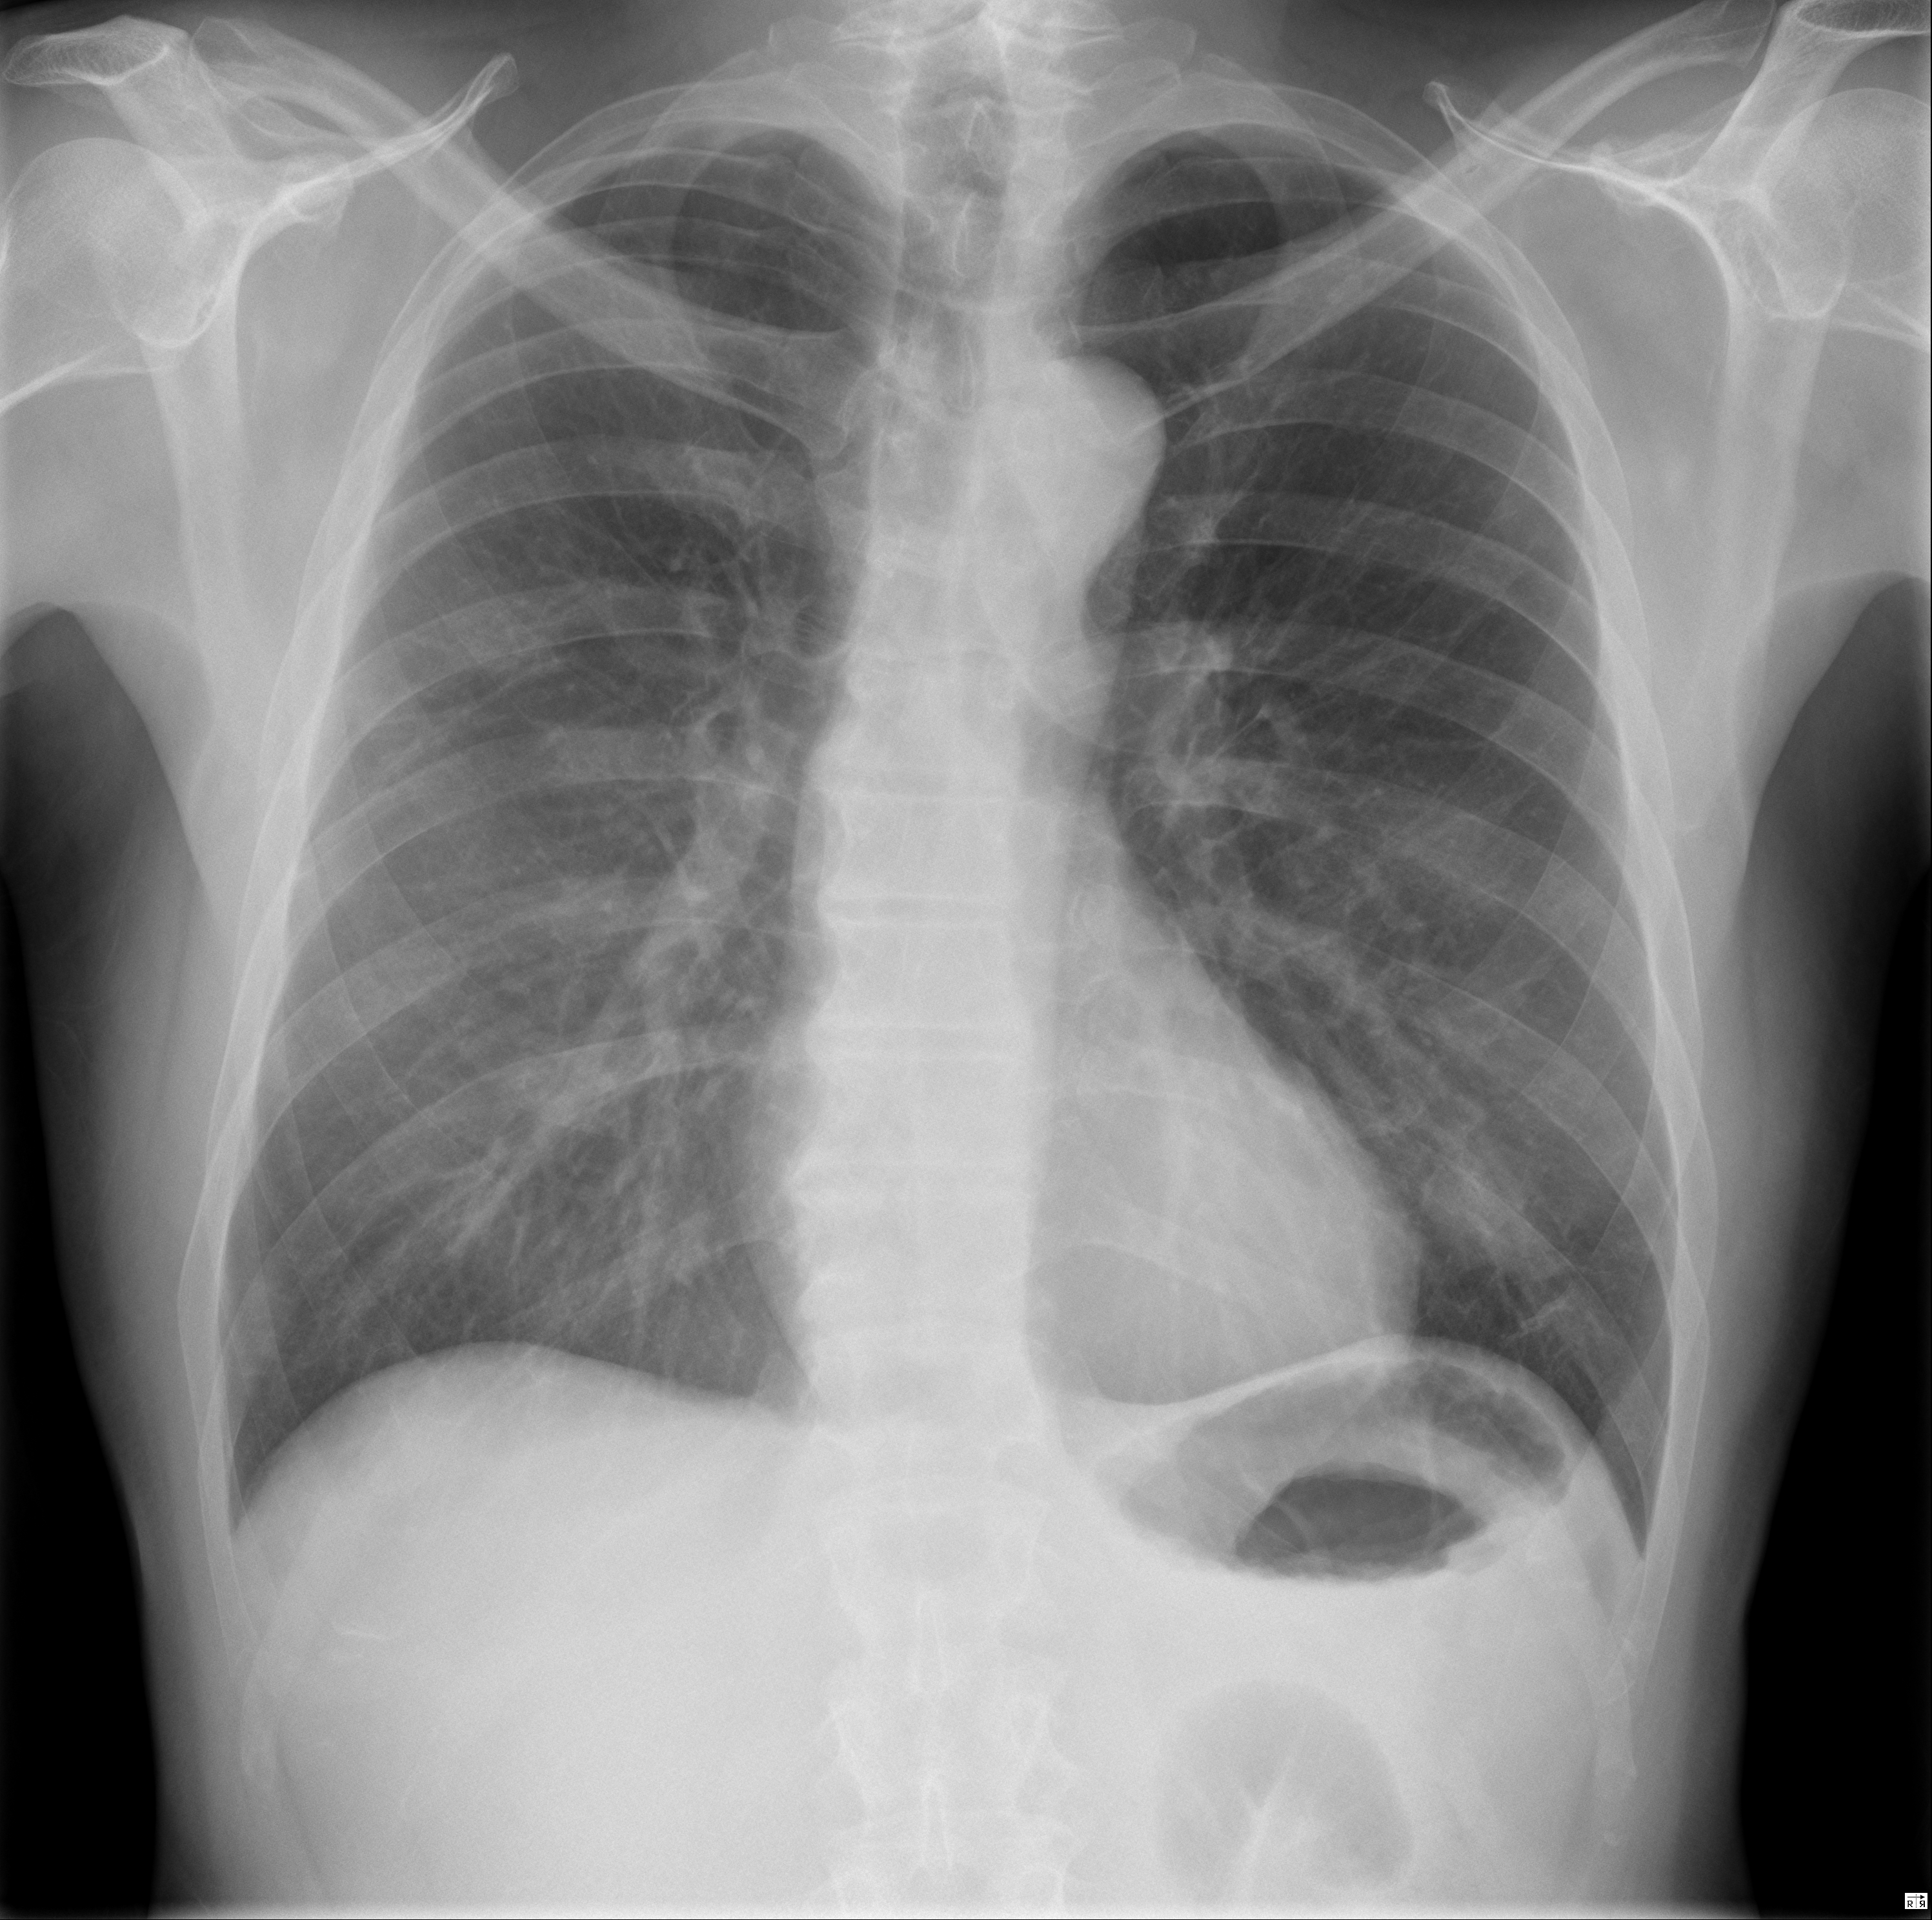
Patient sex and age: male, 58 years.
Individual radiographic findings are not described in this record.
This is a chest radiograph in the posteroanterior (PA) projection.
SARS-CoV-2 swab:
Positive (virus detected).